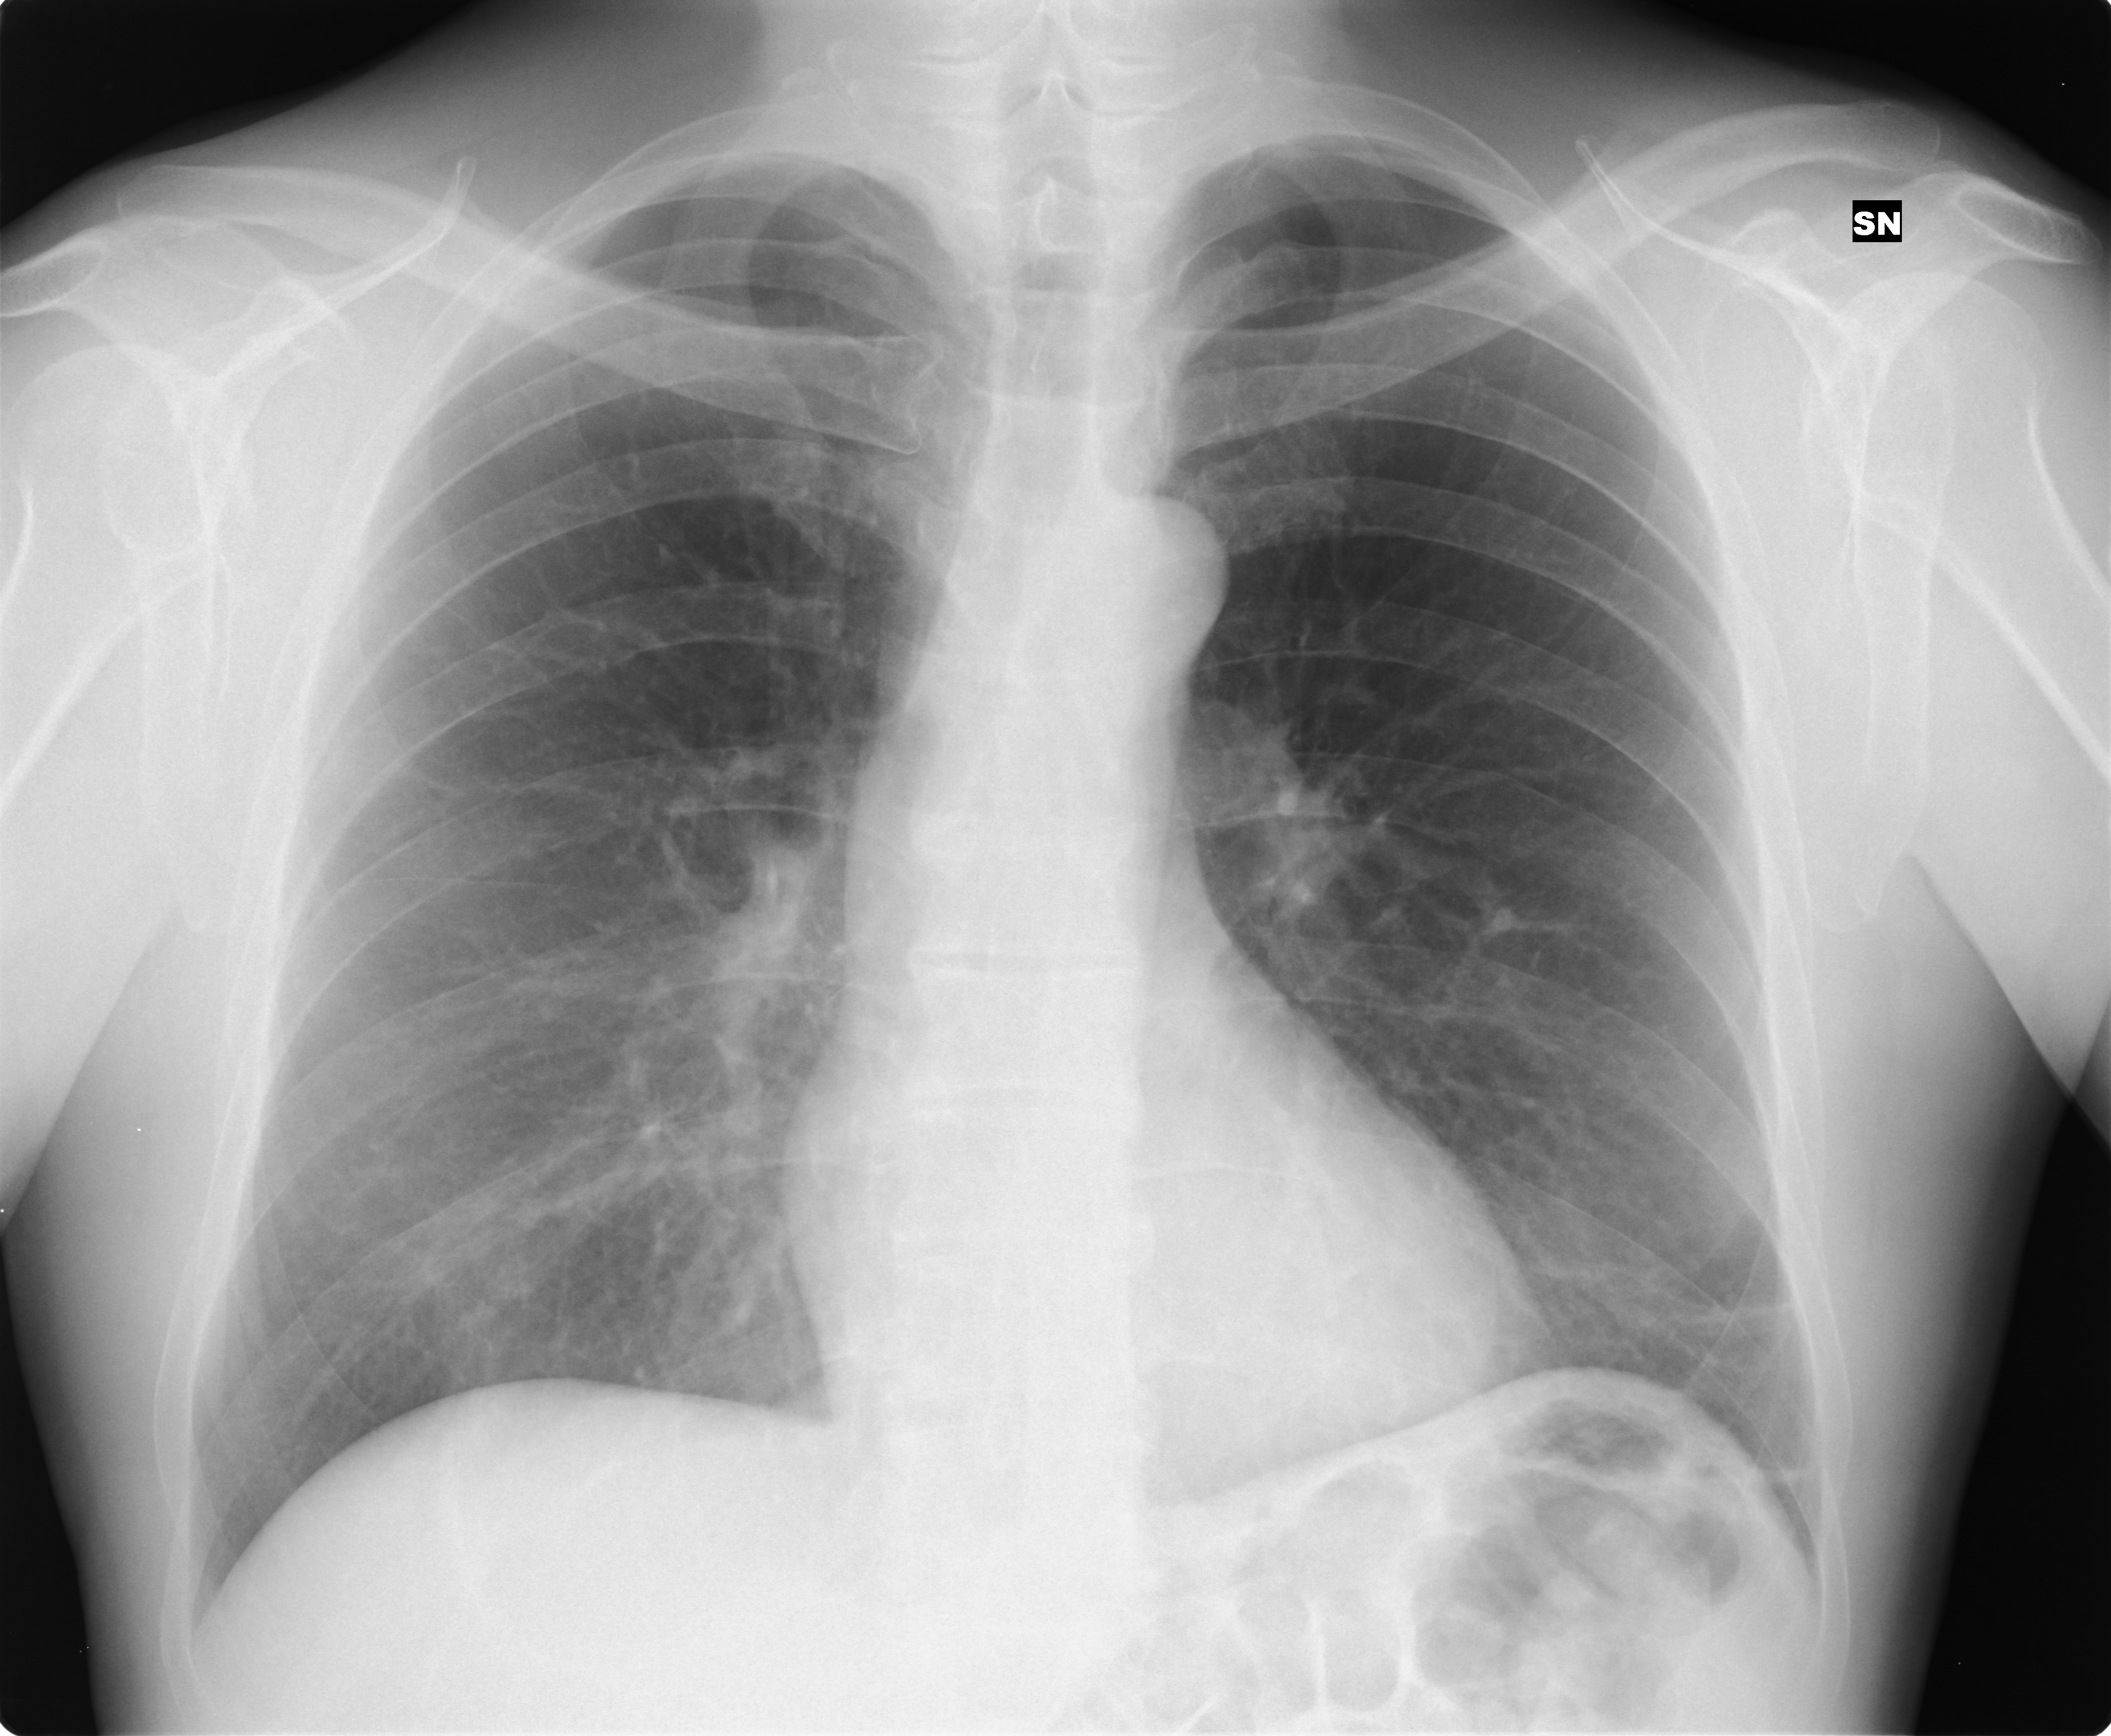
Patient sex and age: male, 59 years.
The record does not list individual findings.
Radiograph of the thorax.
COVID-19 swab result:
Positive.
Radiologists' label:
Abnormal finding present.